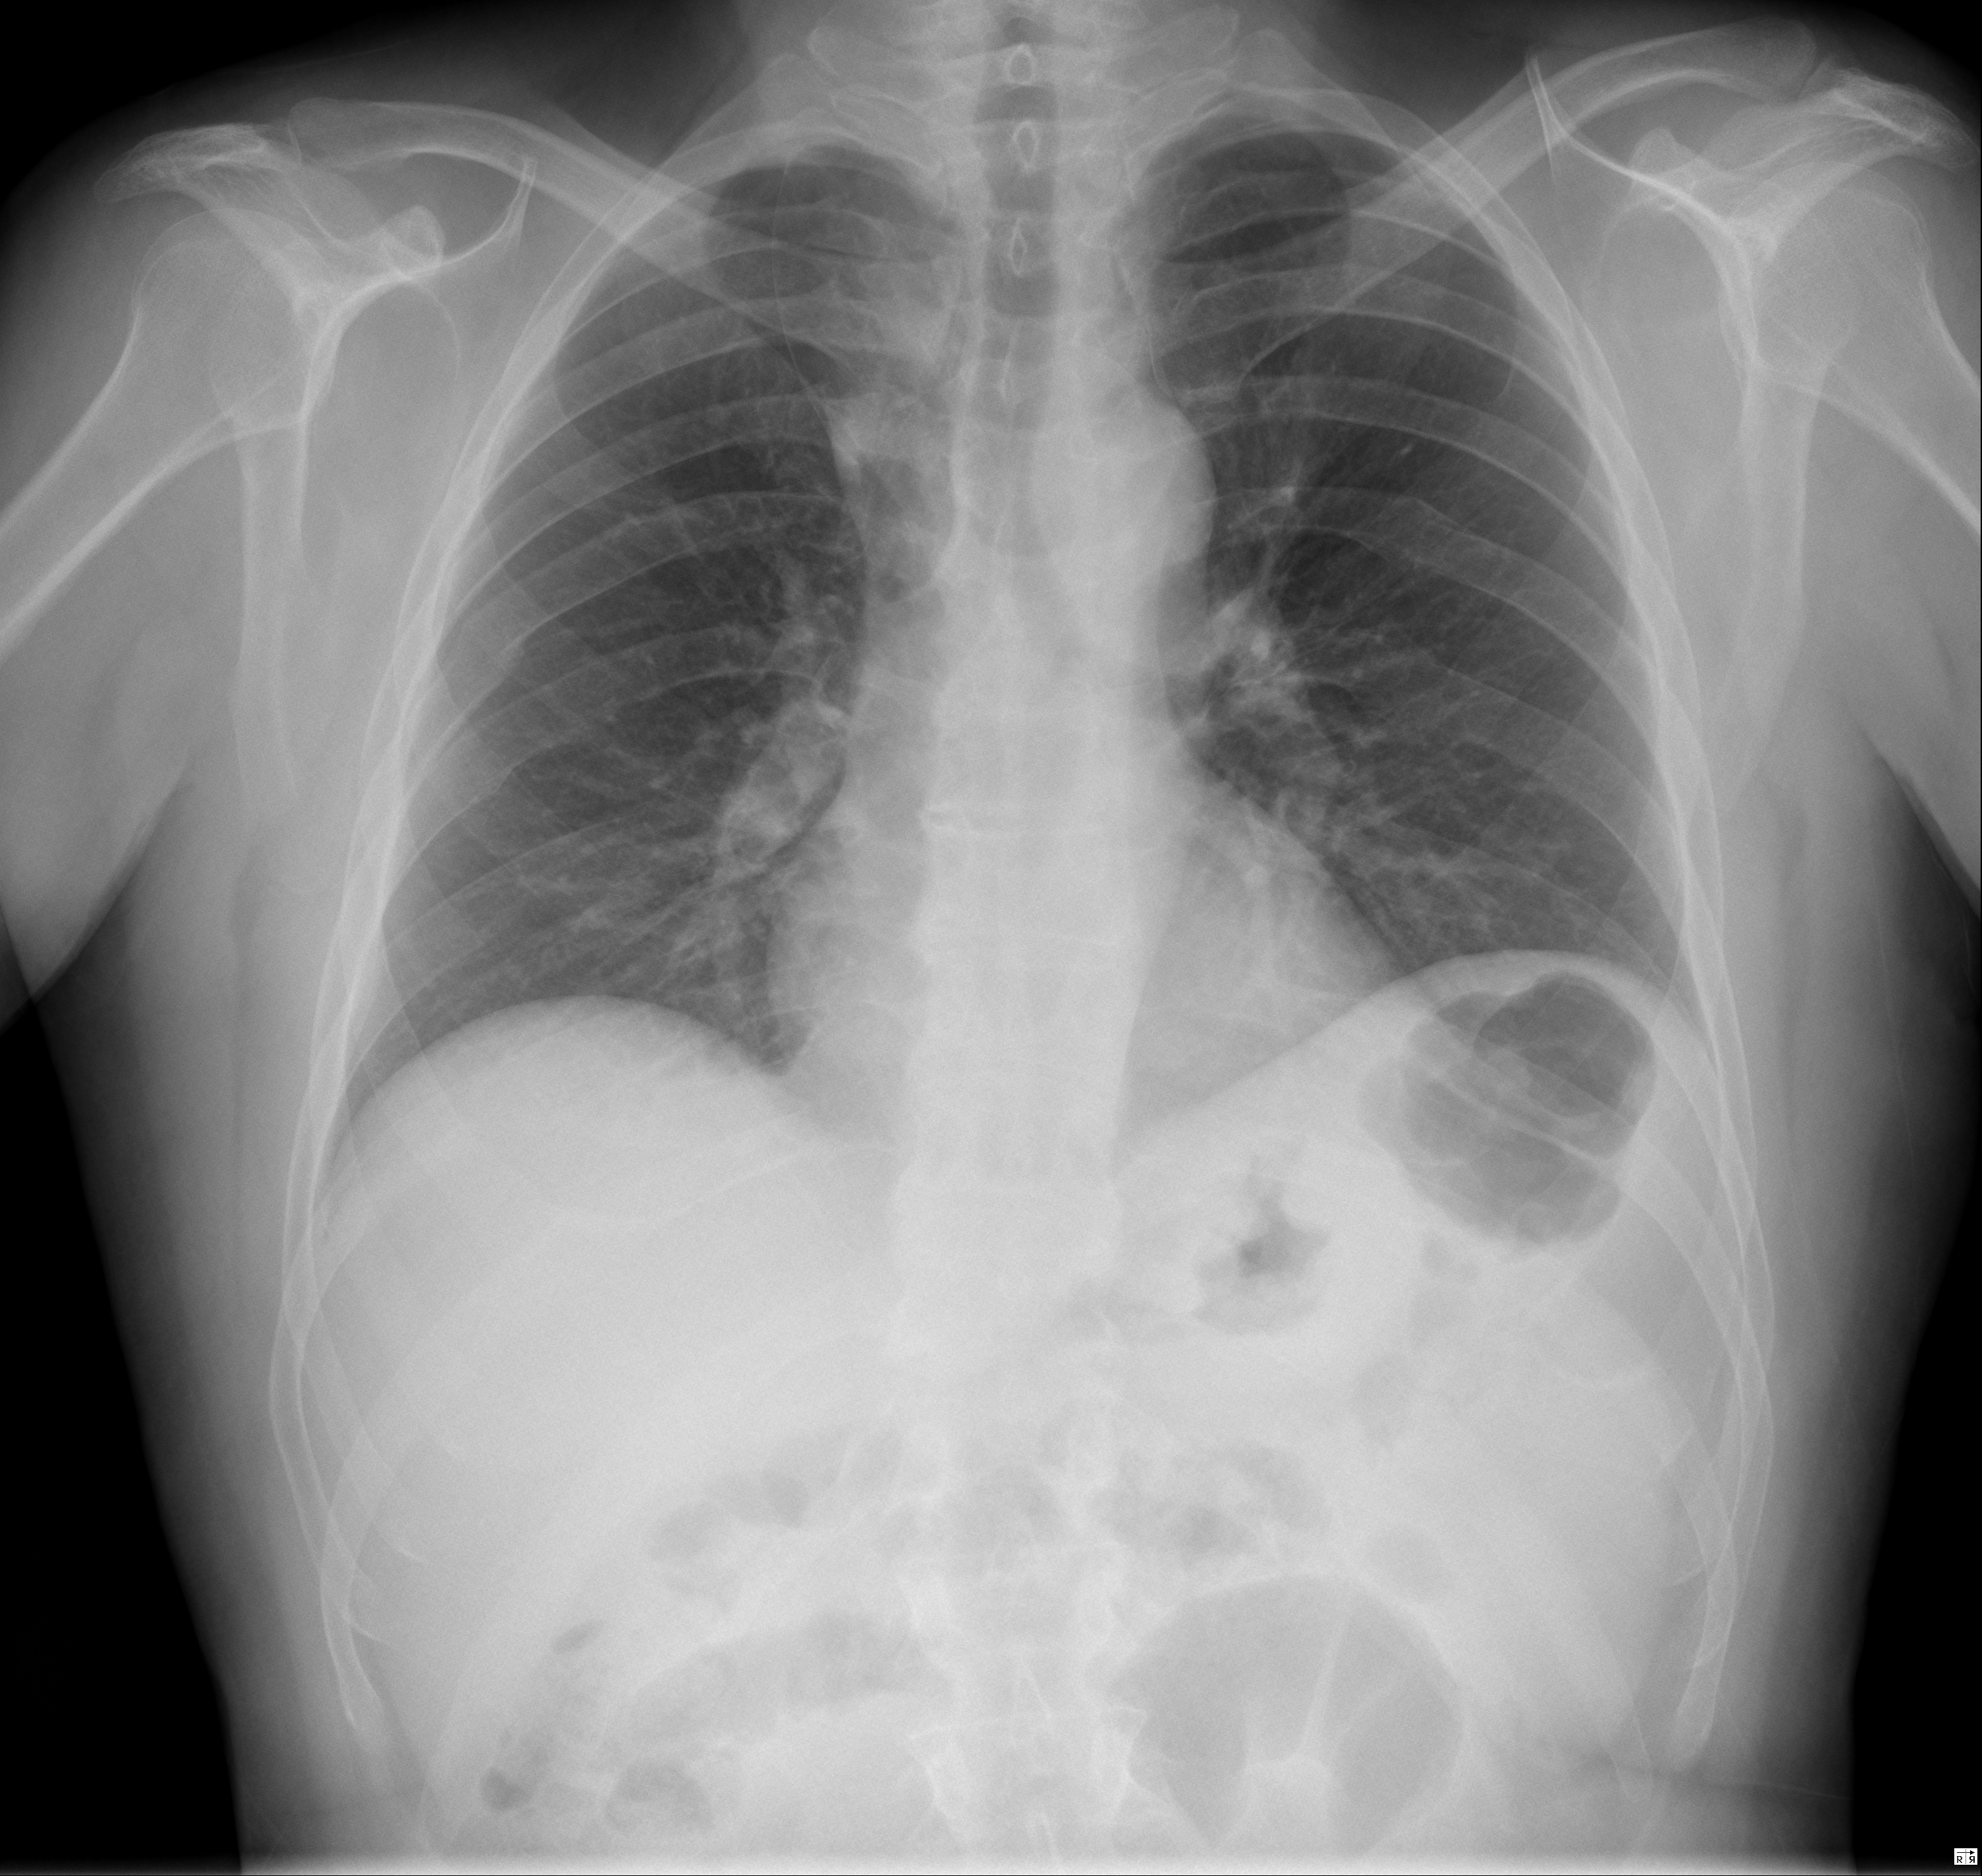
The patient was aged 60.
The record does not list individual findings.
{"exam": "chest X-ray", "projection": "PA", "sex": "male", "covid19_swab": "negative"}